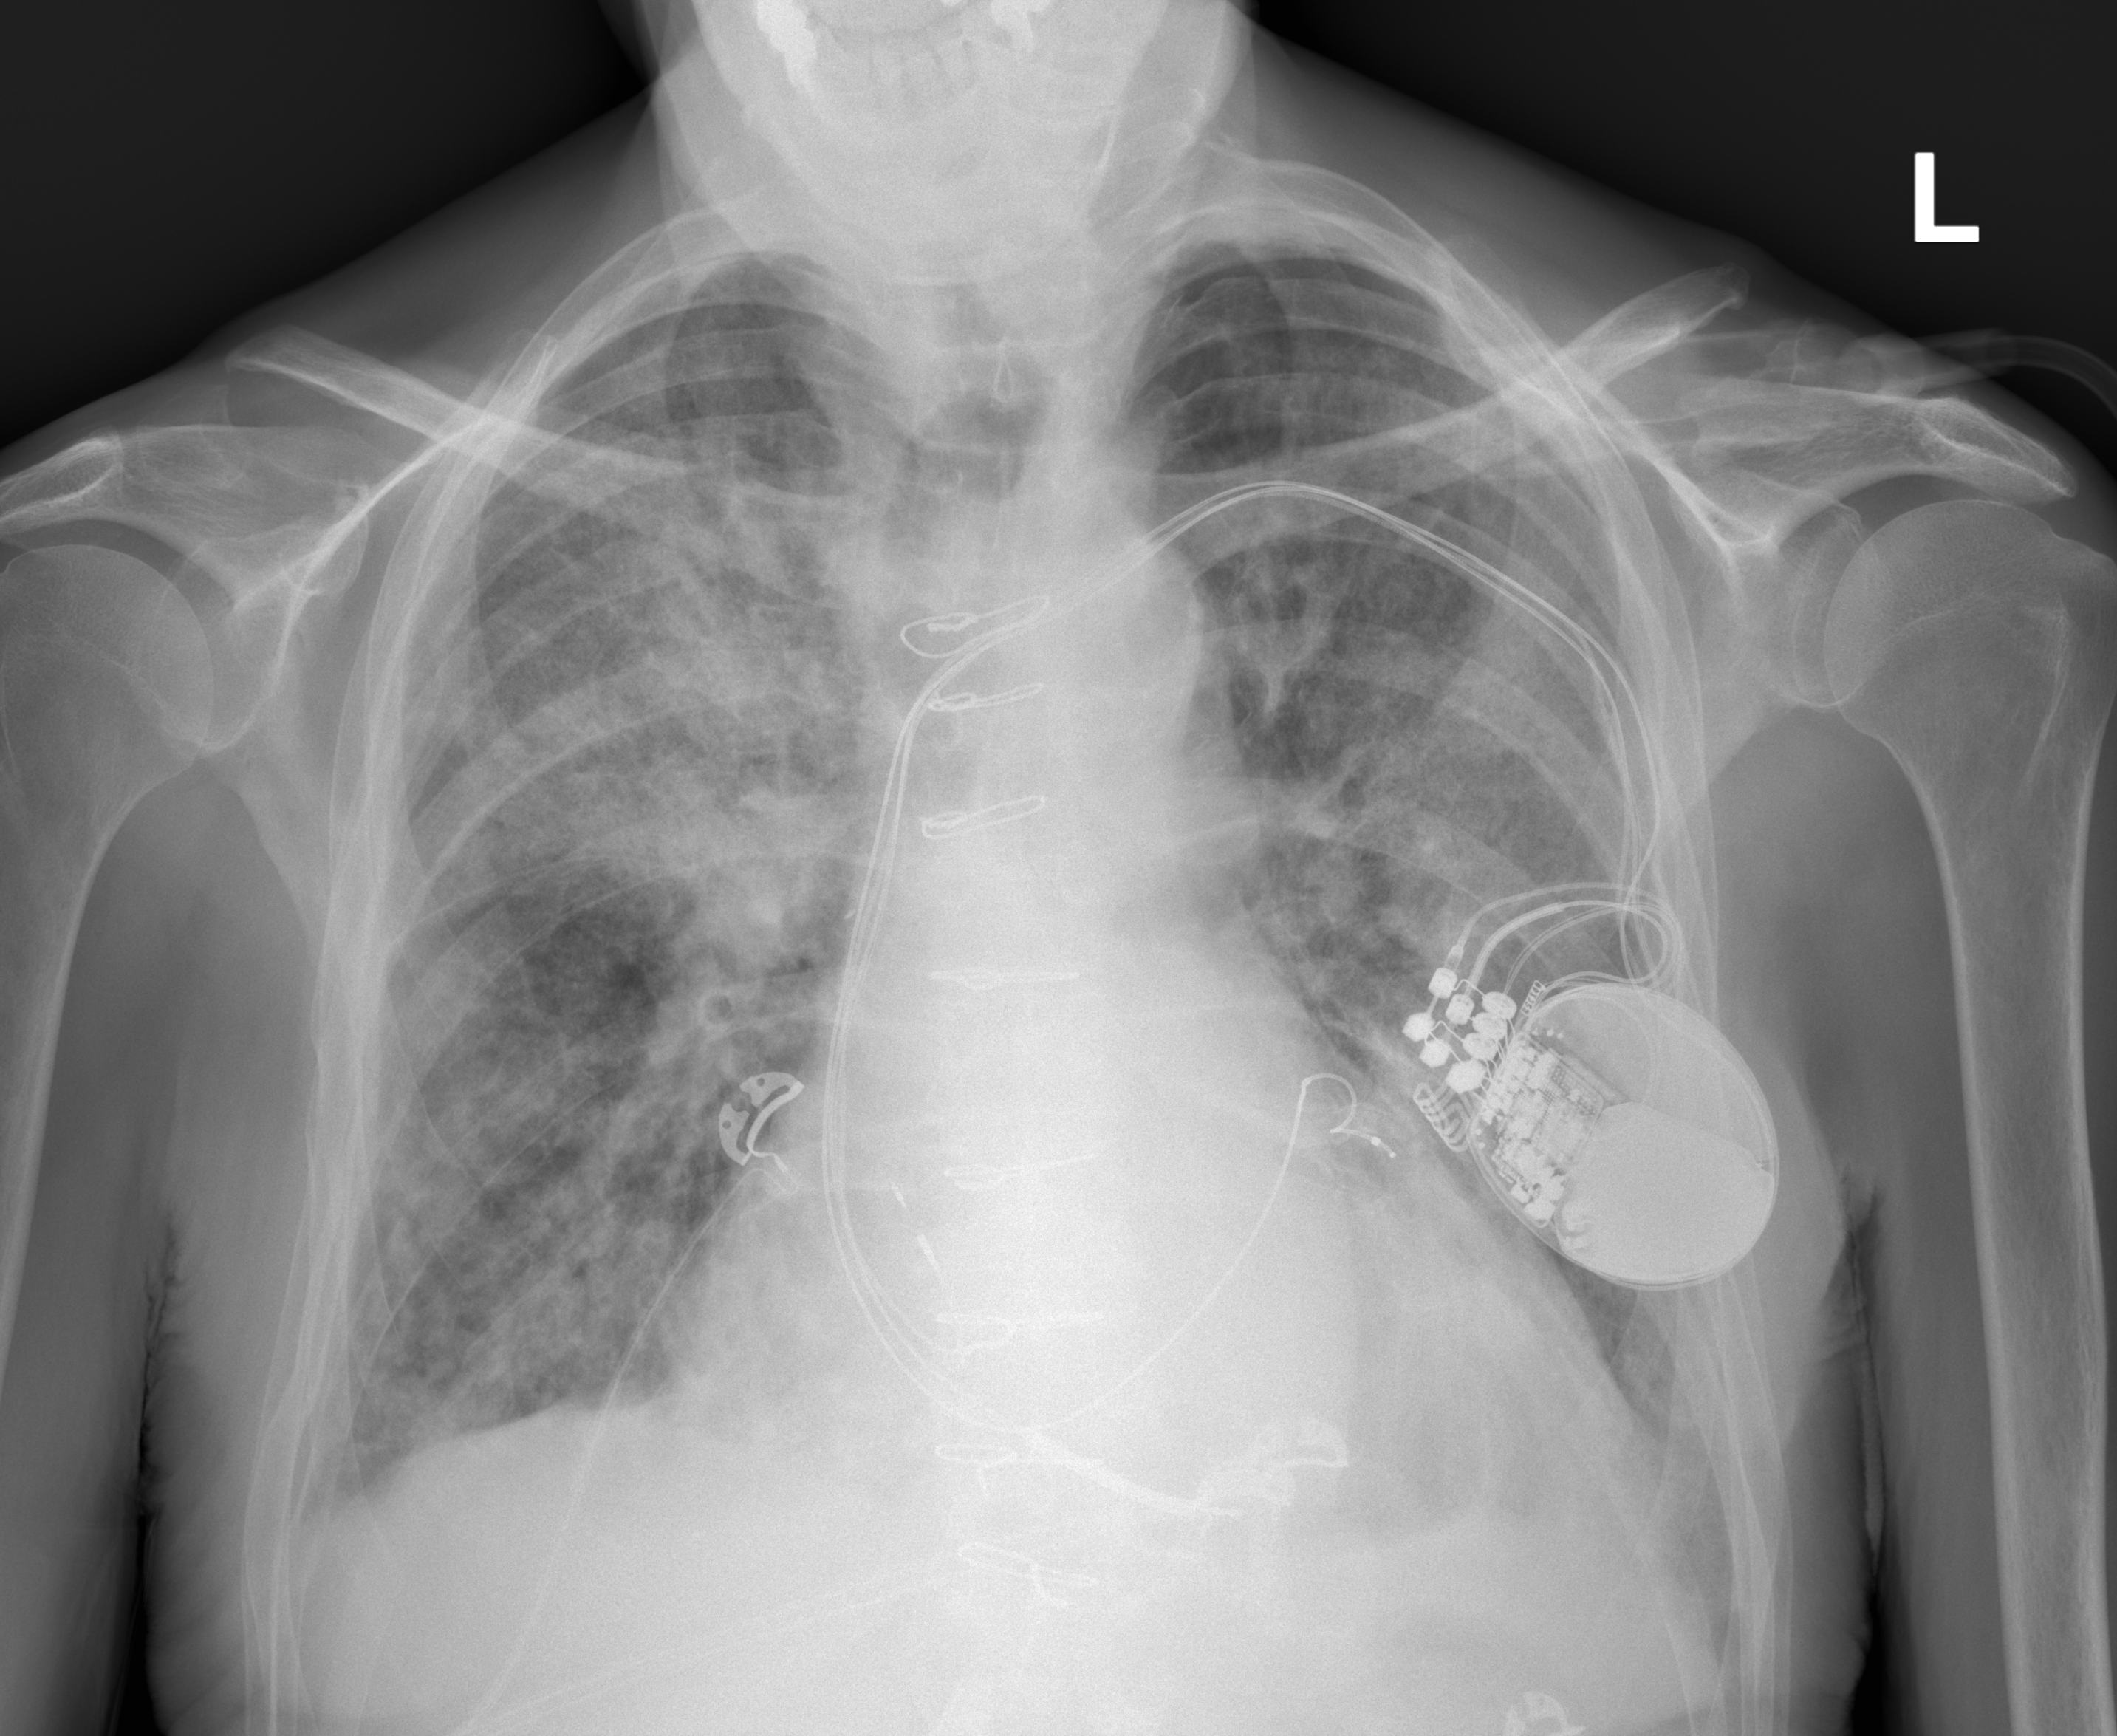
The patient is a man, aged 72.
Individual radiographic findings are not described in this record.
Plain film of the chest, AP (anteroposterior) view.
The nasopharyngeal swab was positive for SARS-CoV-2.
A radiological abnormality was recorded.